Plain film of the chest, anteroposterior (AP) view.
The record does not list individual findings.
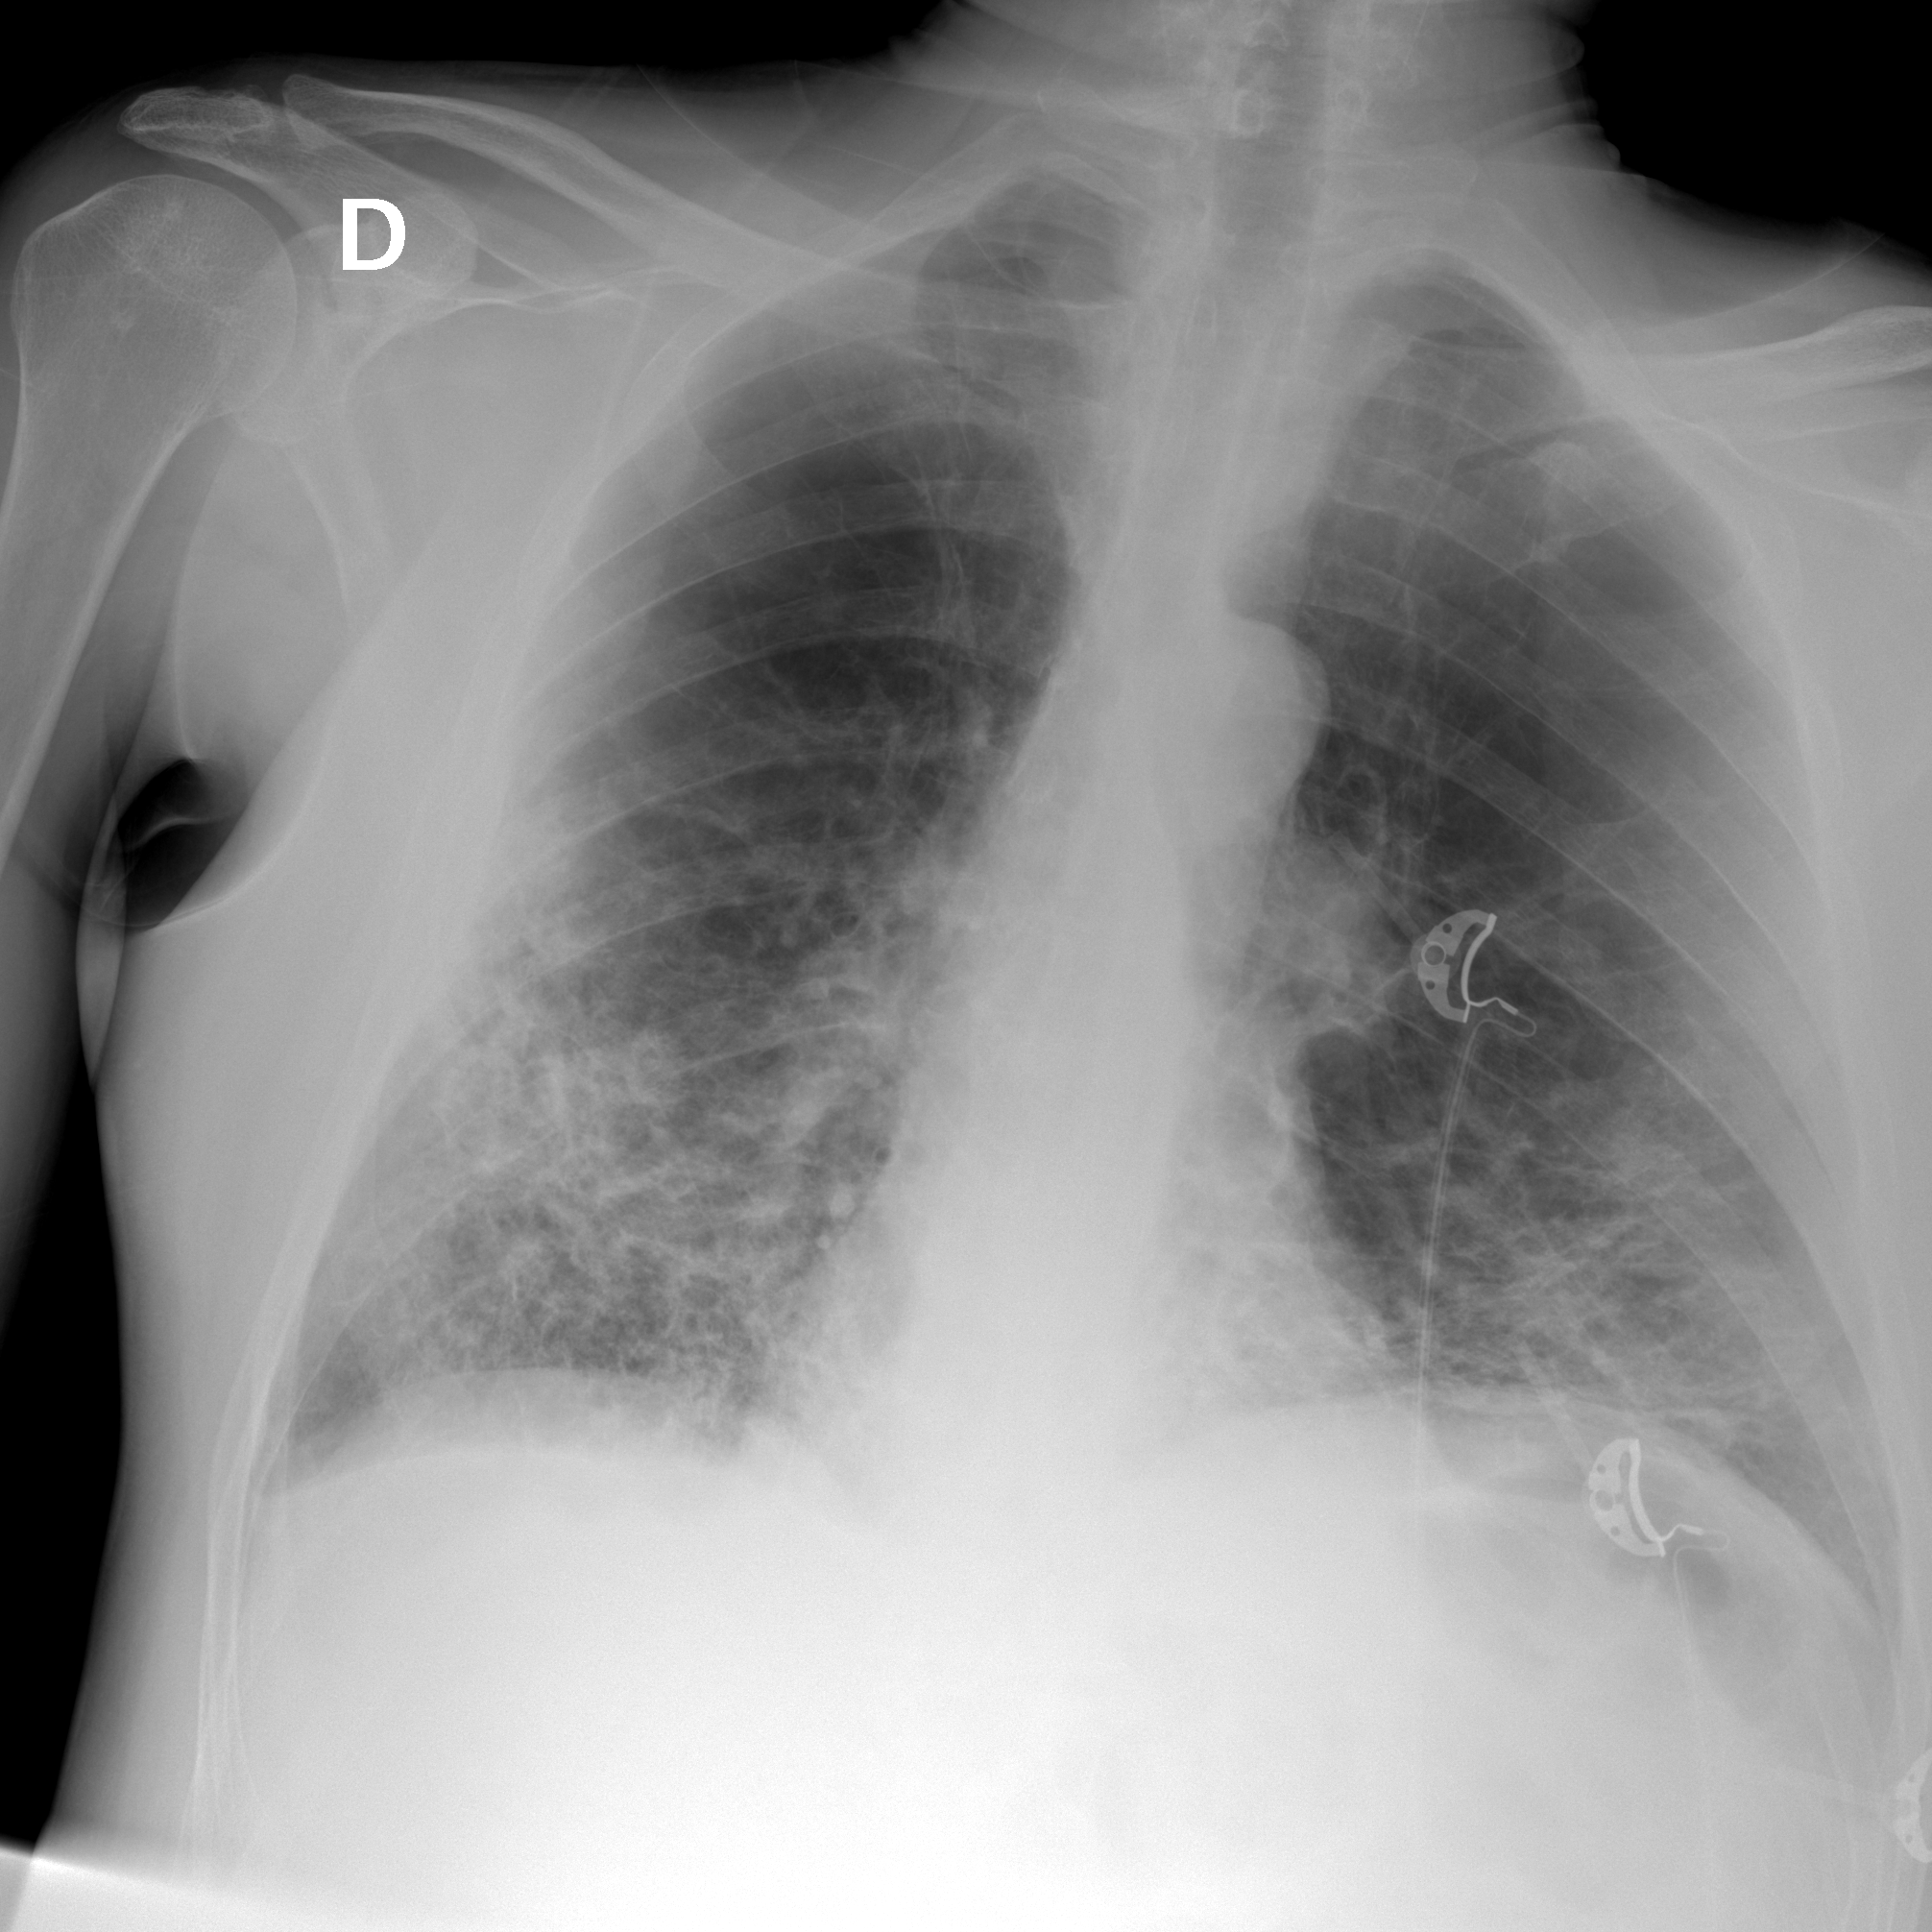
SARS-CoV-2 swab result: positive (virus detected)